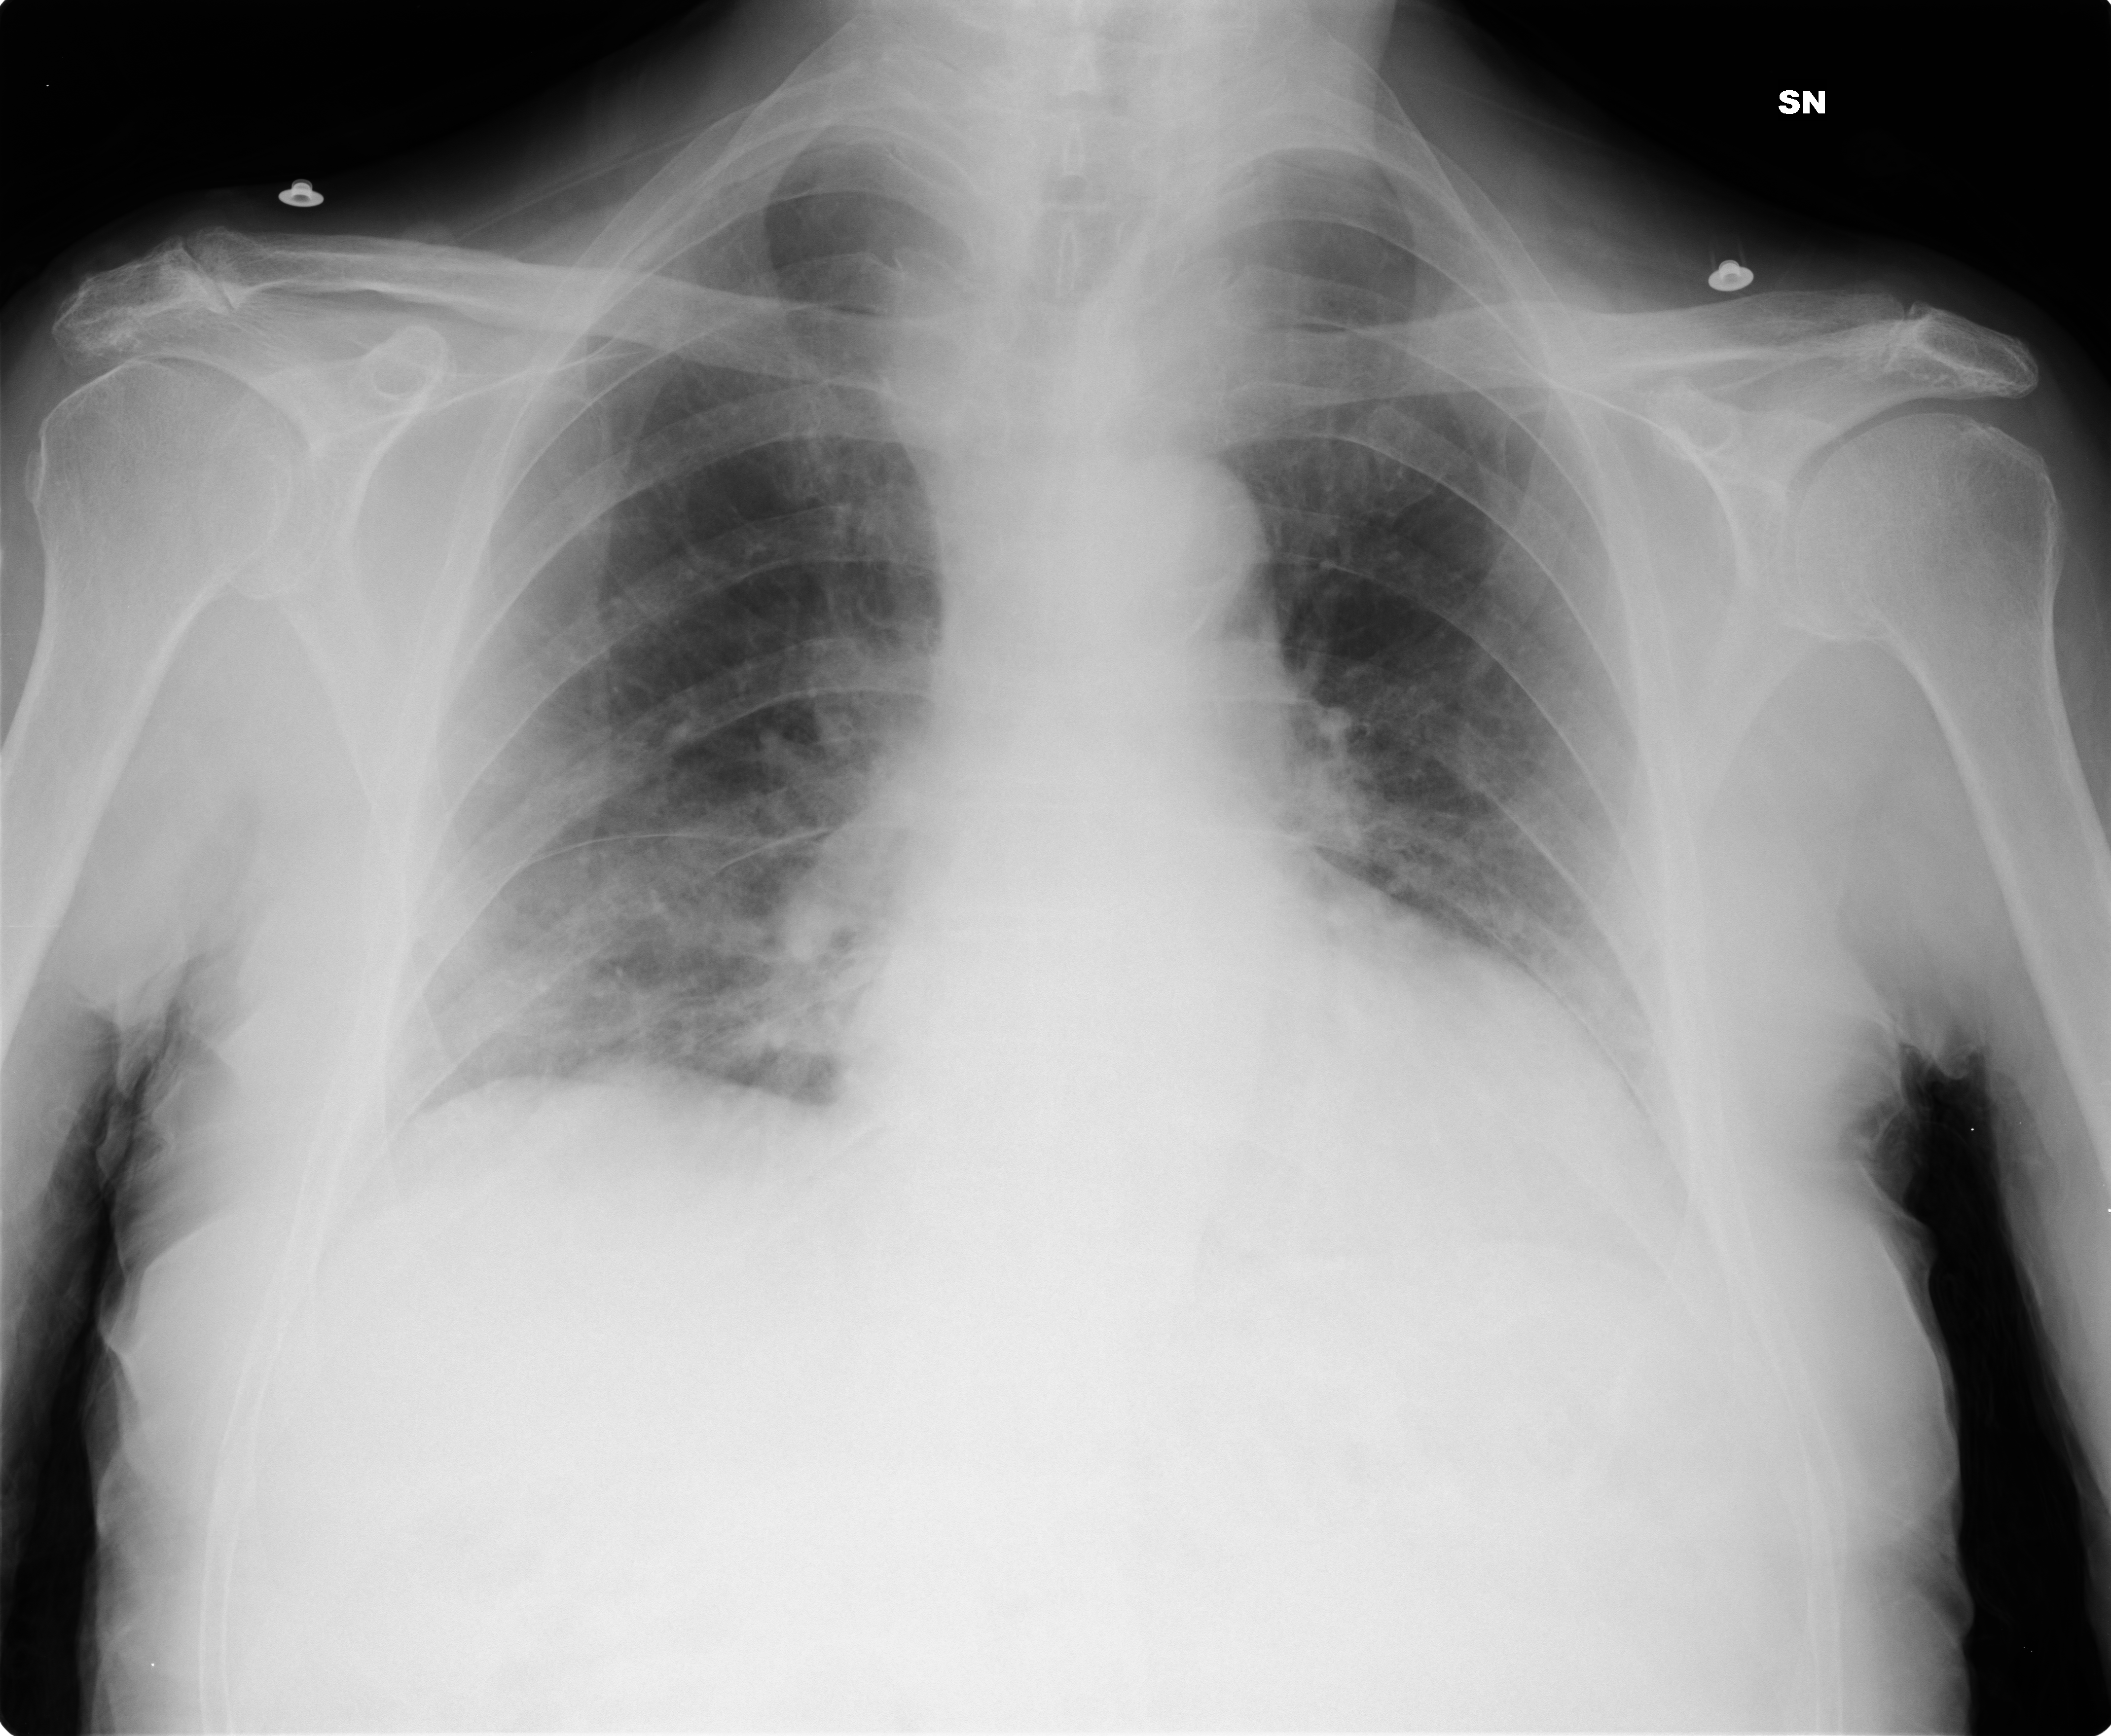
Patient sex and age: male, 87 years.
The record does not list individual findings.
Chest X-ray.
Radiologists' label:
Abnormal finding present.
COVID-19 swab result:
Positive (virus detected).